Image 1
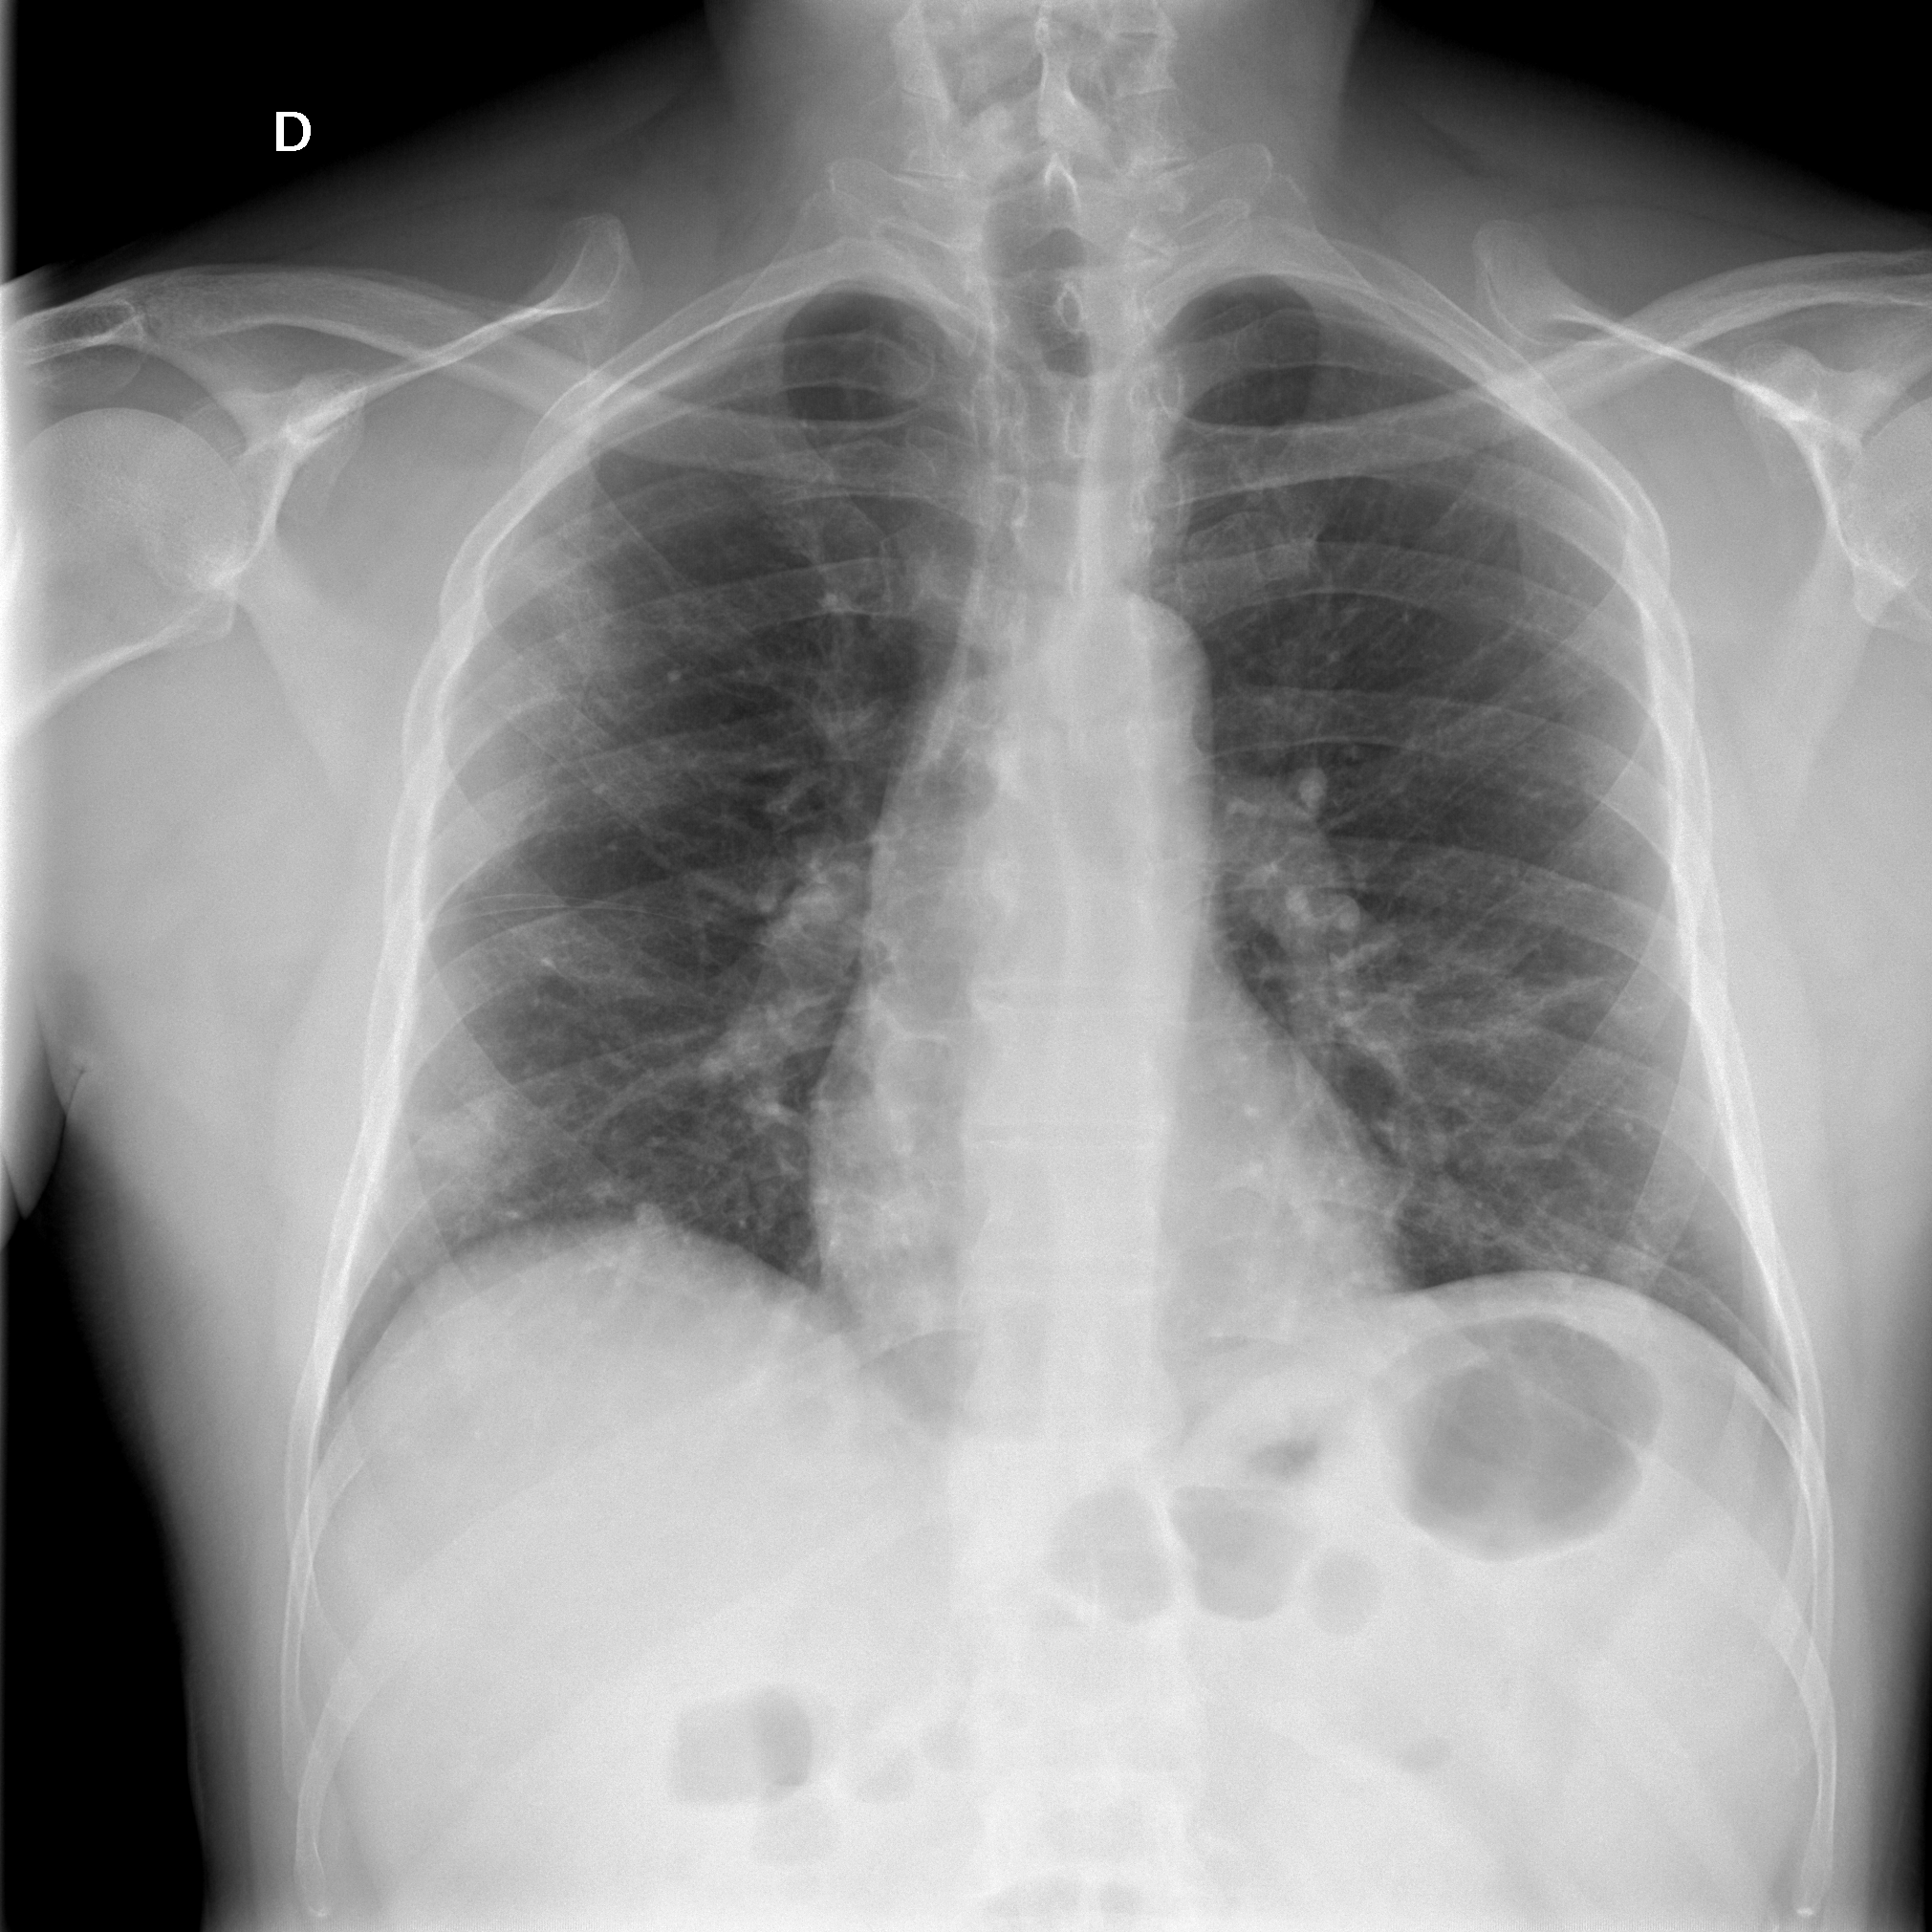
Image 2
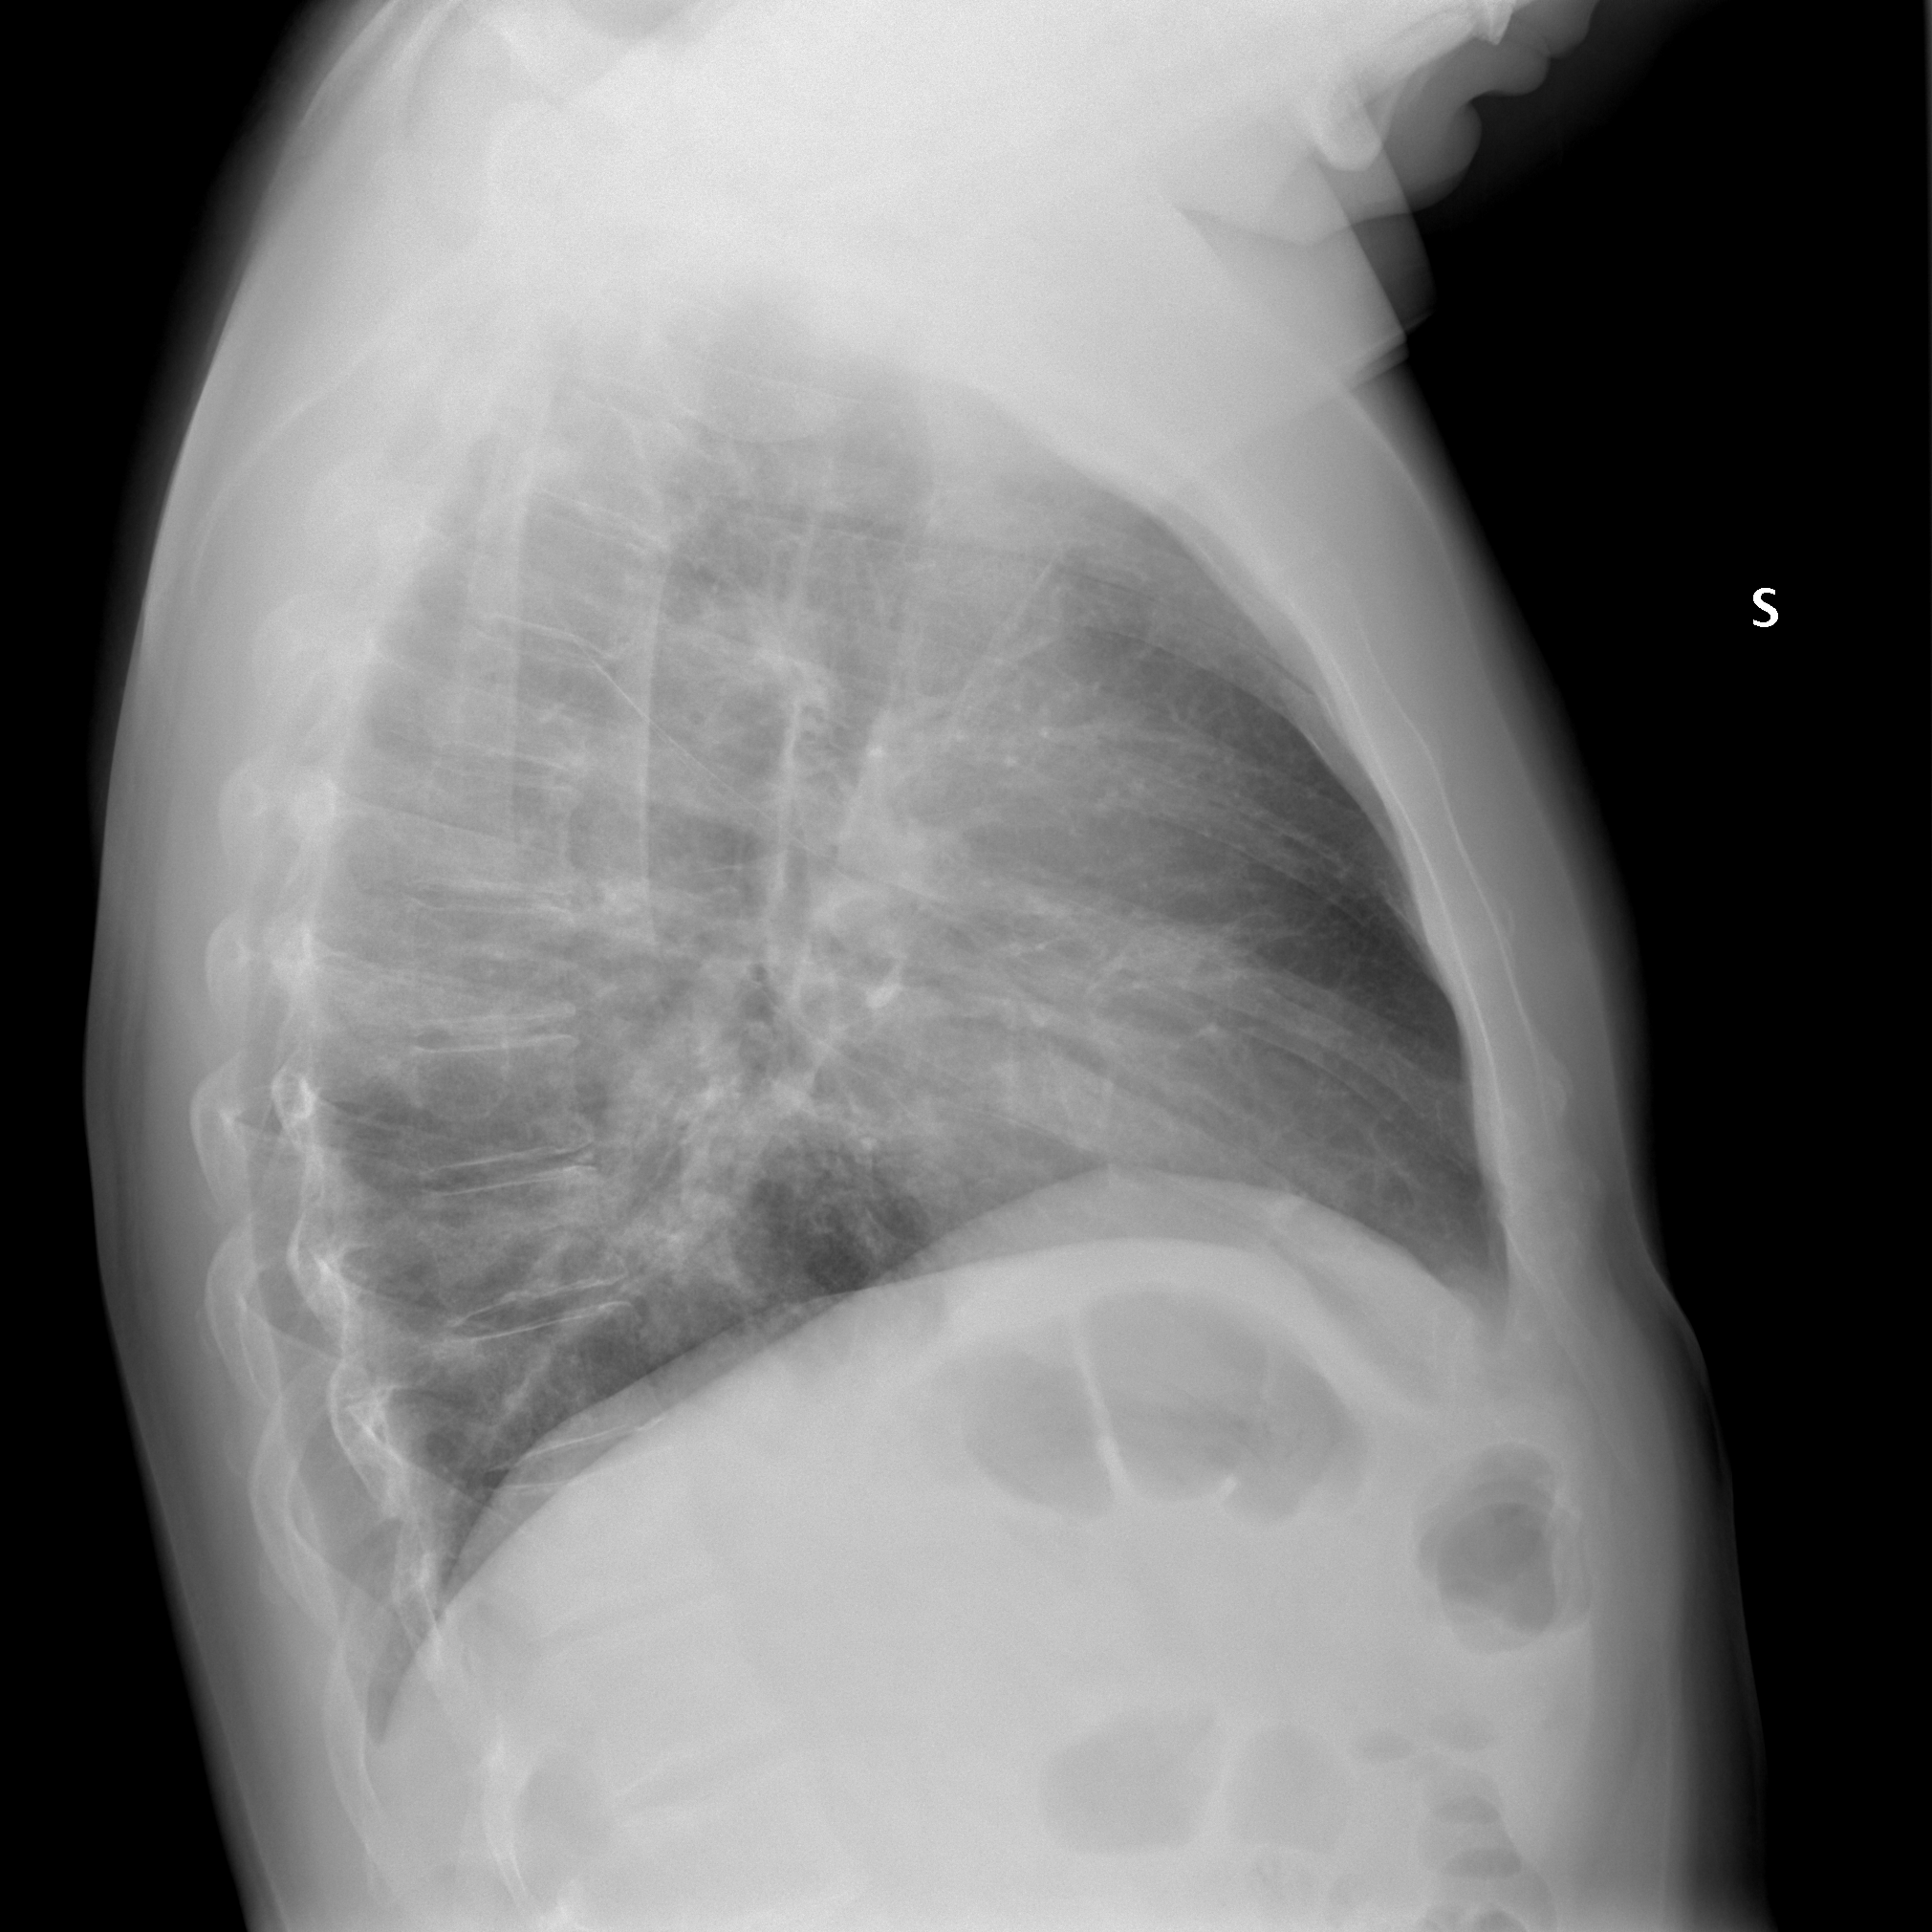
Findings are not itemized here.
Study: chest X-ray
View: PA (Image 1), lateral (Image 2)
SARS-CoV-2 swab result: positive